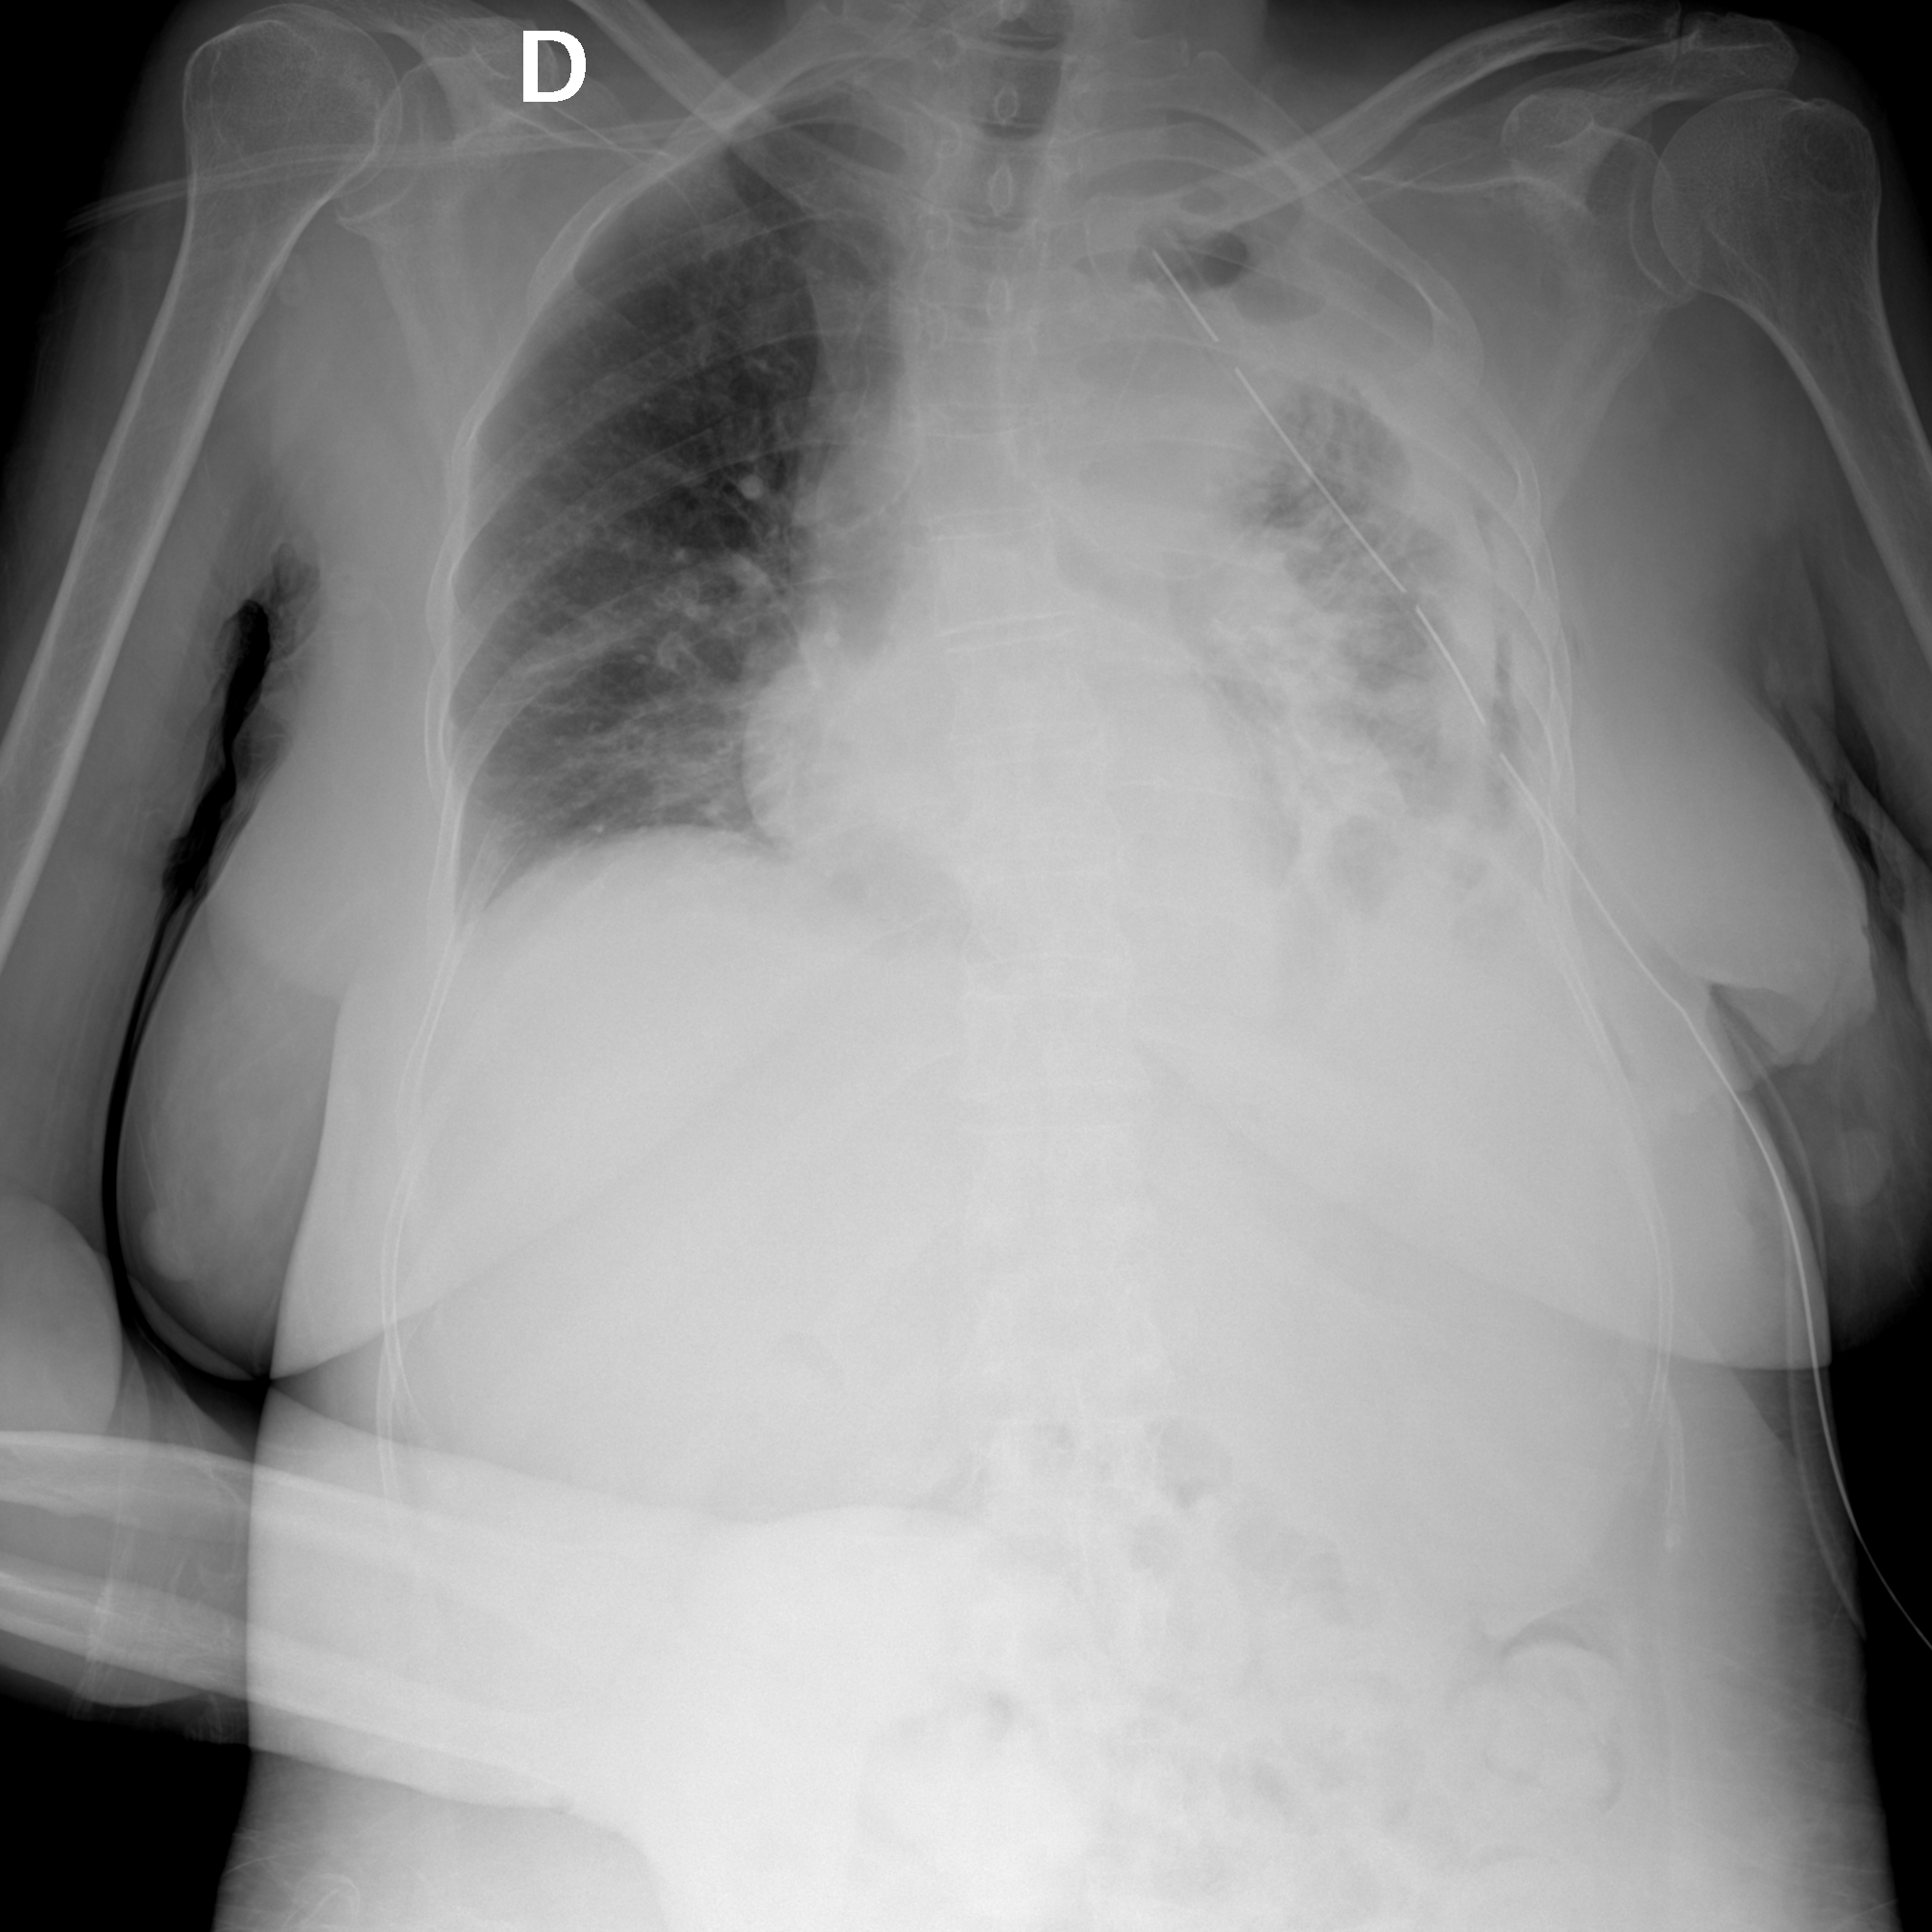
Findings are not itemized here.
This is a chest radiograph in the AP projection.
The patient tested negative for COVID-19 on a nasopharyngeal swab.
A radiological abnormality was recorded.